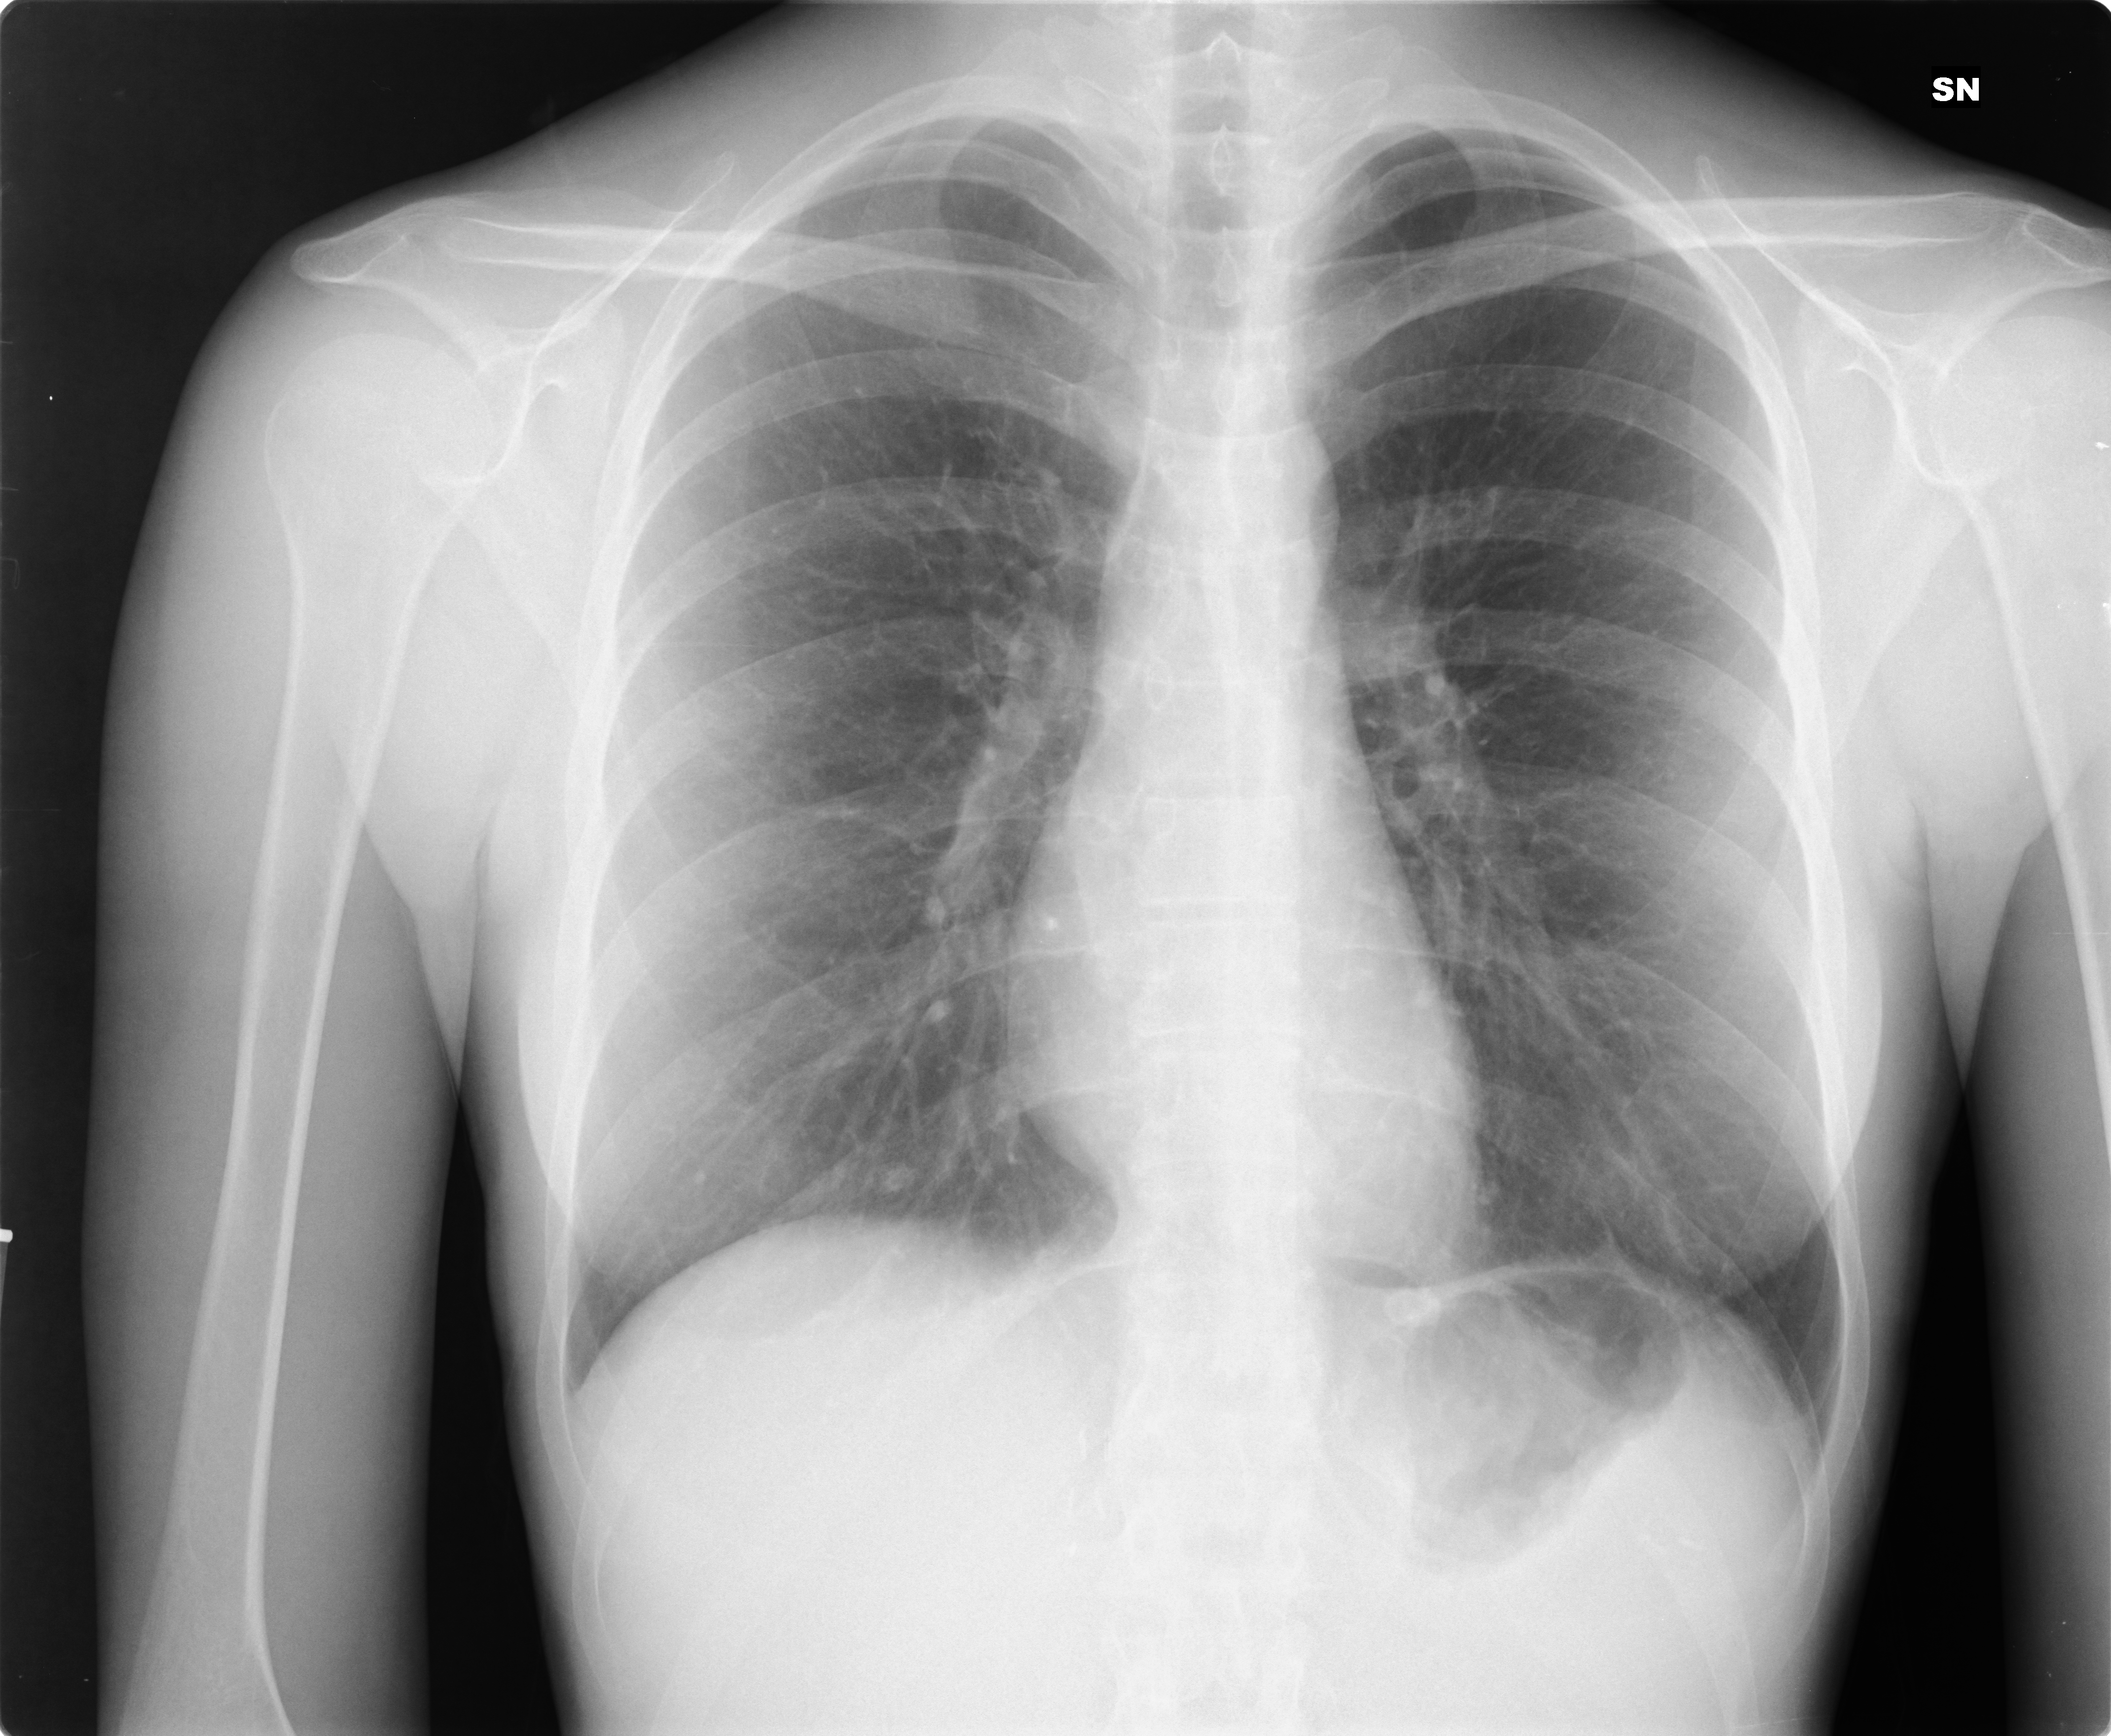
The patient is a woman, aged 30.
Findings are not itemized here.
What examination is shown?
Radiograph of the thorax.
The patient tested negative for COVID-19 on a nasopharyngeal swab.
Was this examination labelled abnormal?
No. Radiologists recorded no apparent lung abnormality.